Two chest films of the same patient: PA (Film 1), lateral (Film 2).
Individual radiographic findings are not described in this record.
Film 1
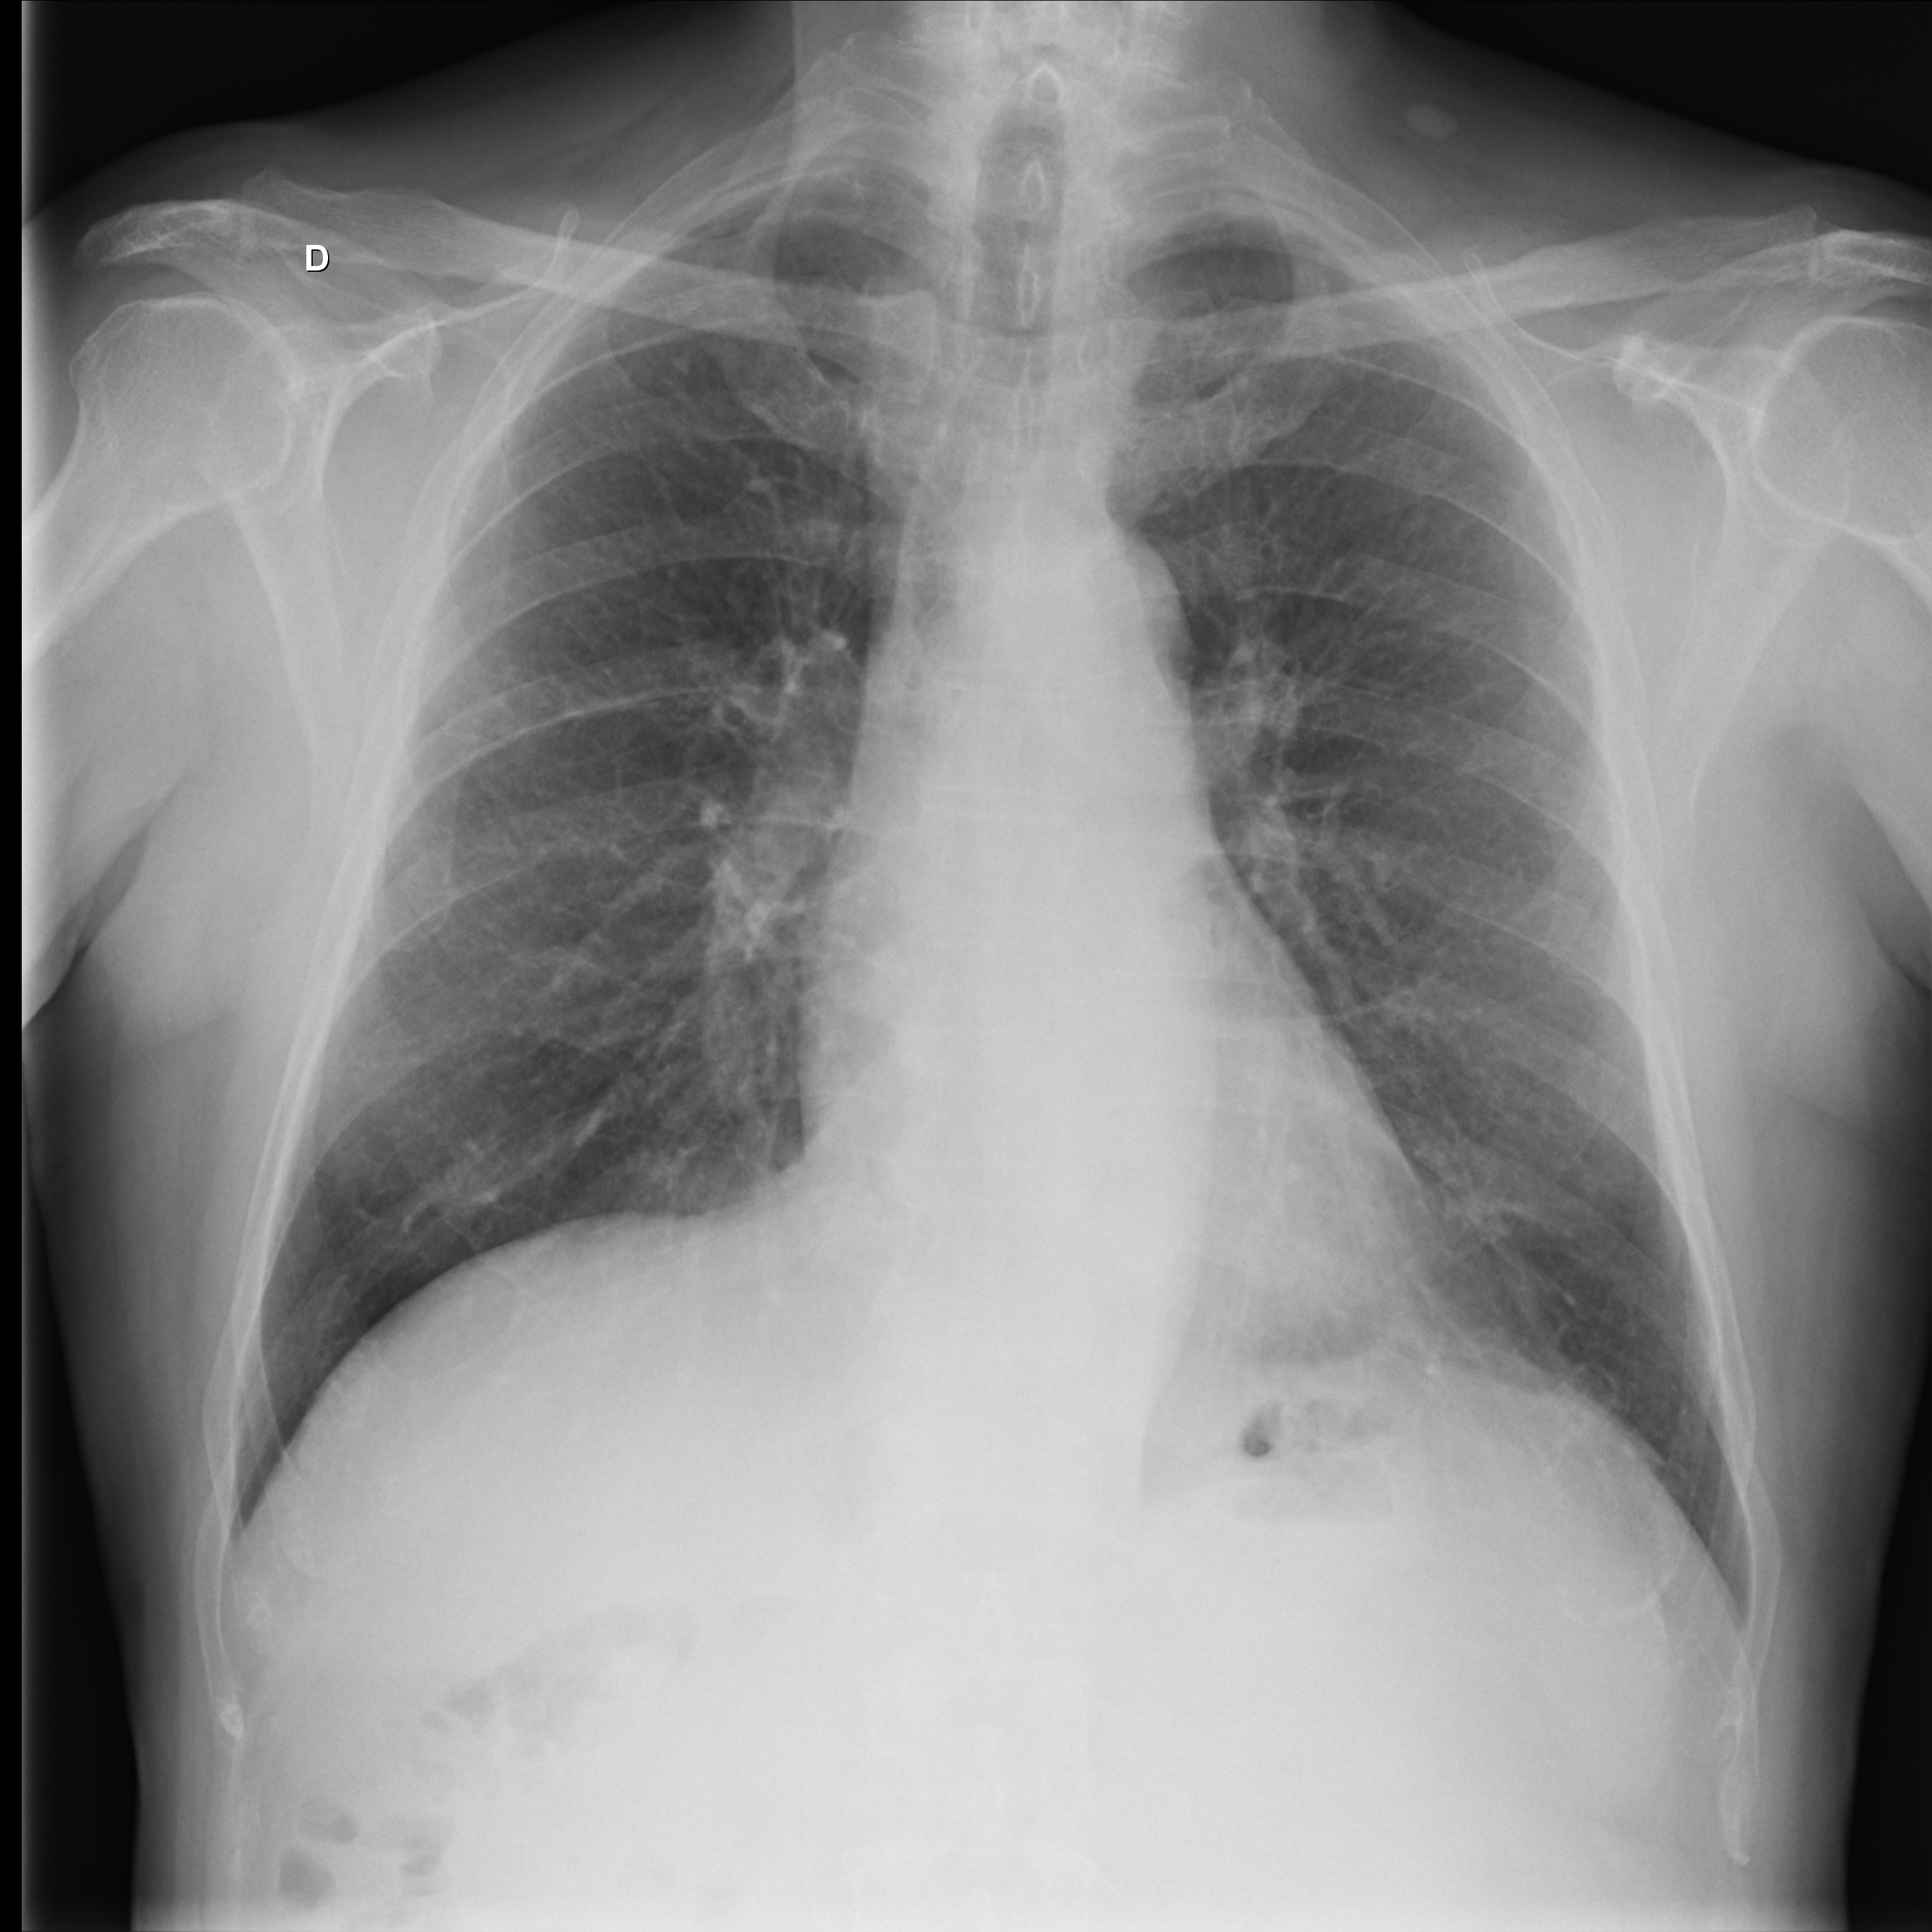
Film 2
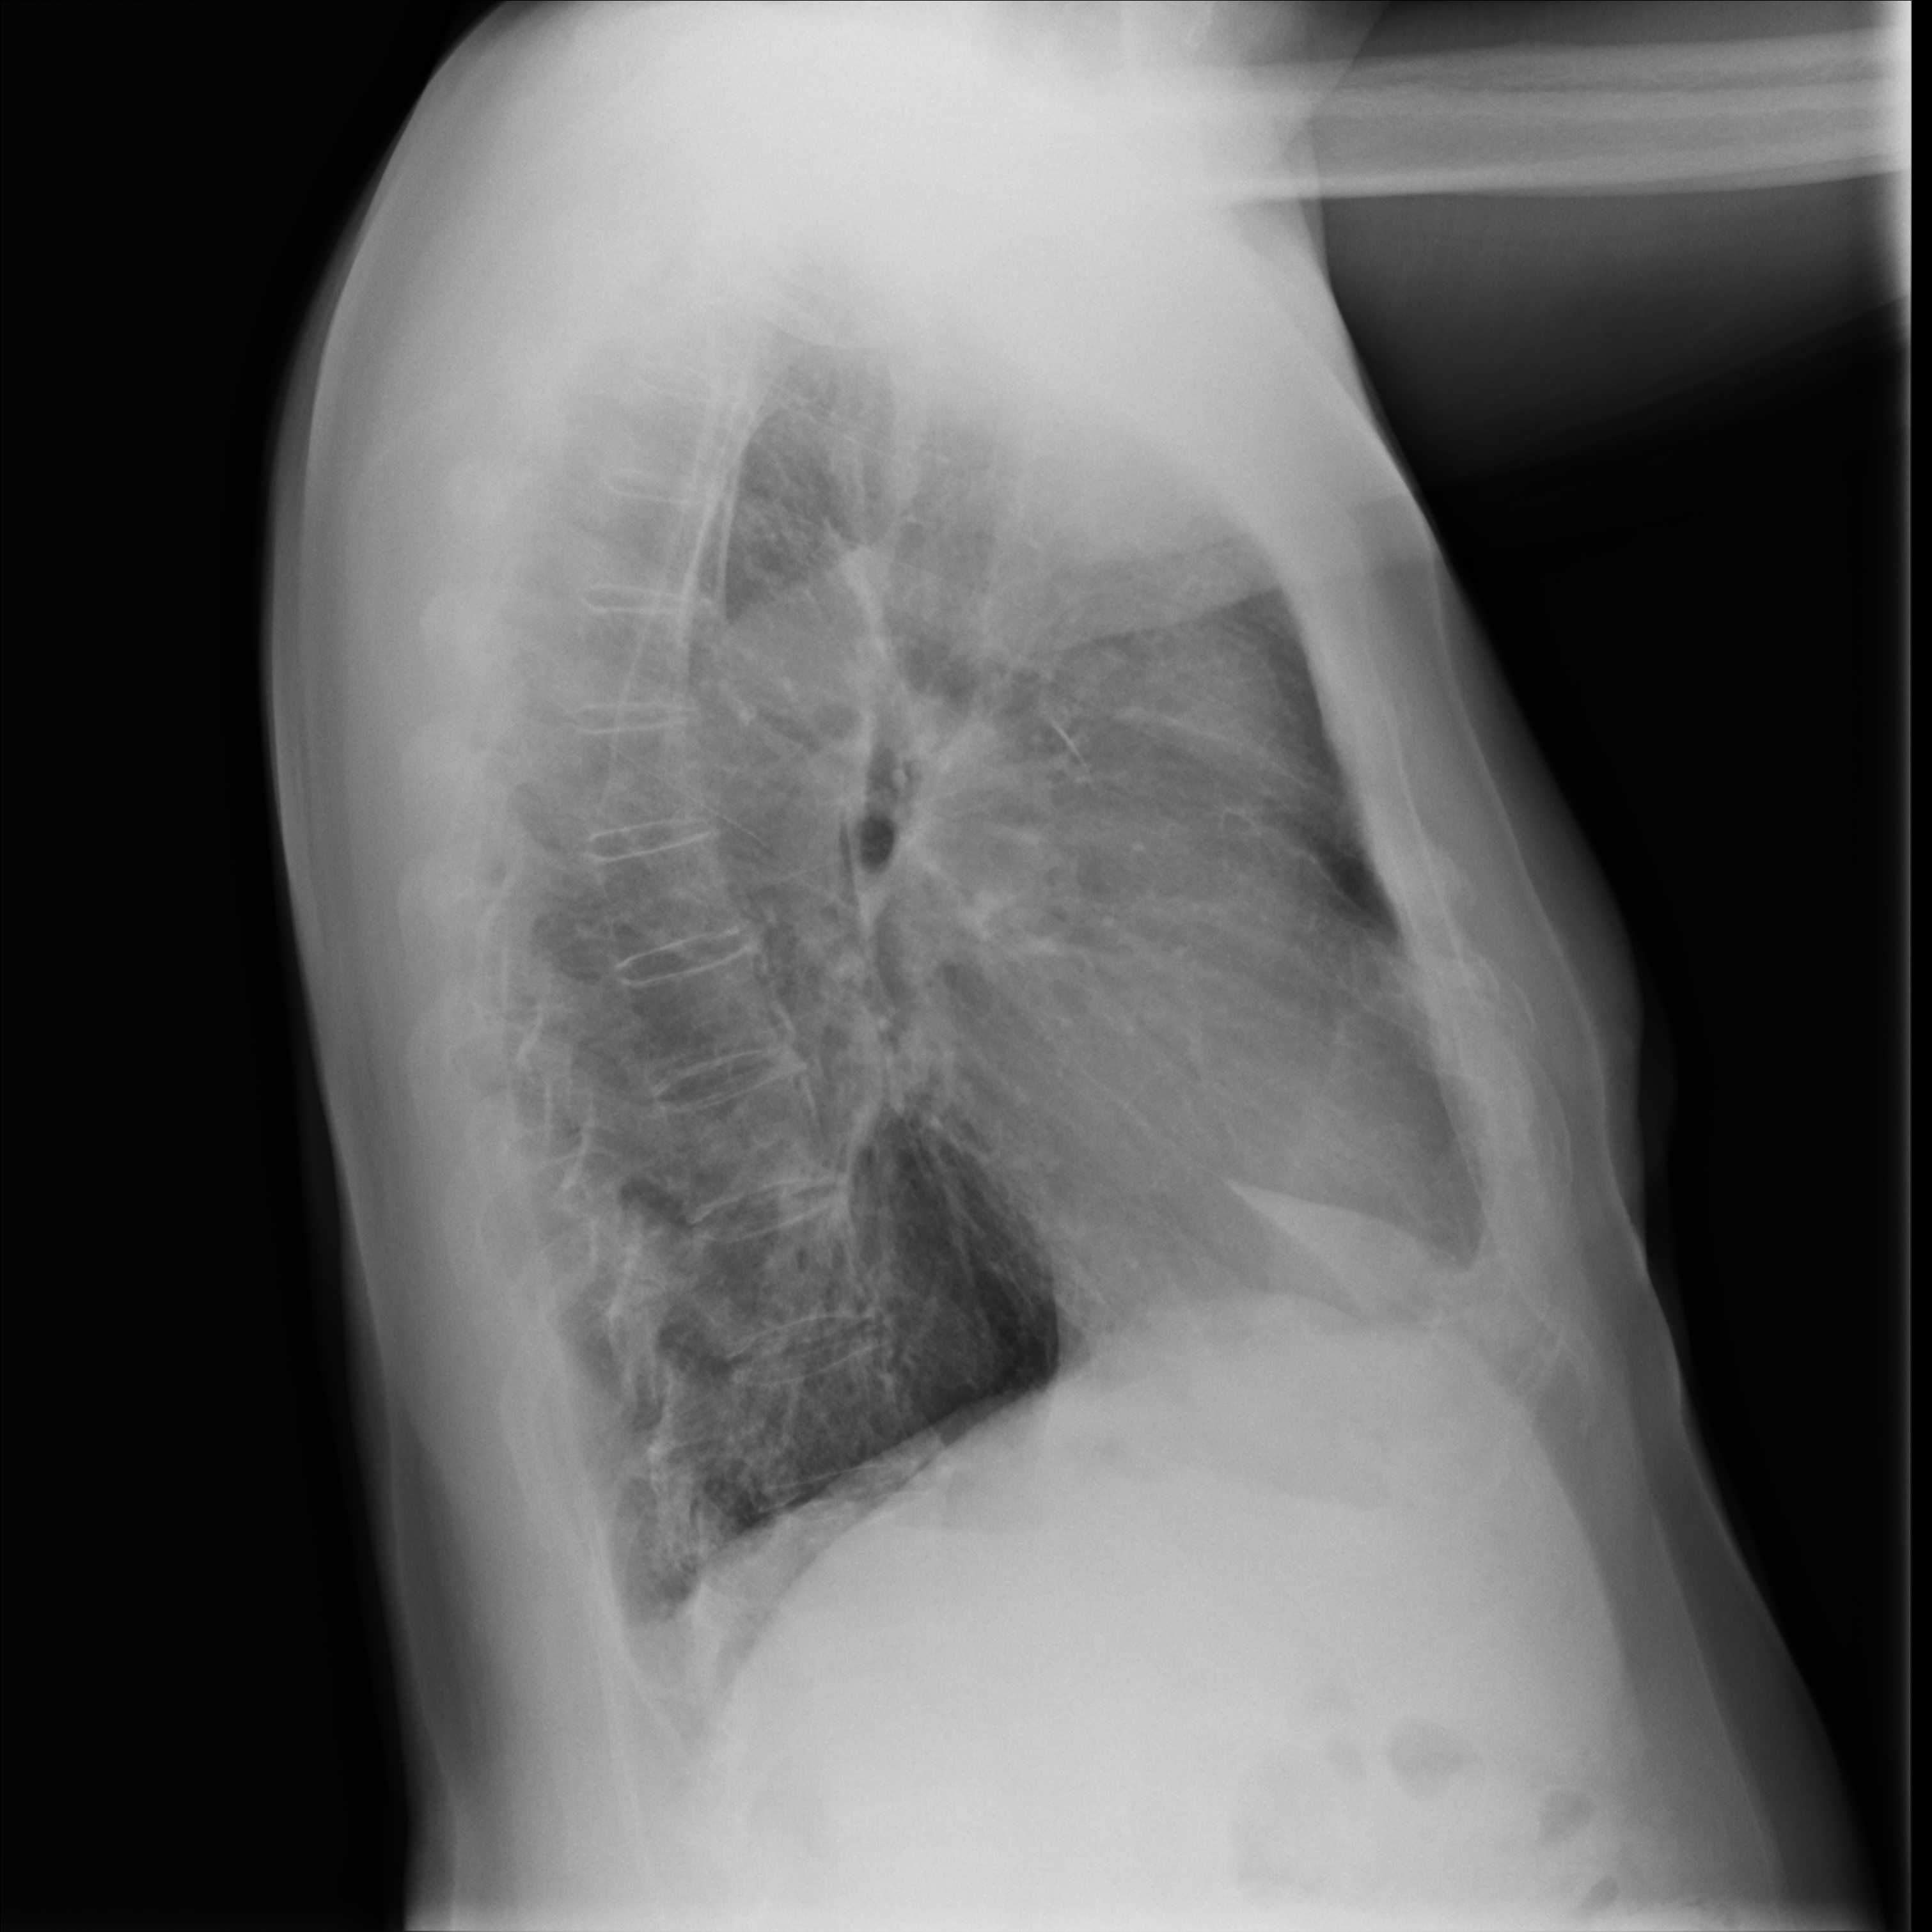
The nasopharyngeal swab was negative for SARS-CoV-2.
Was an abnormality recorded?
No. According to the record, there is no apparent lung pathology.